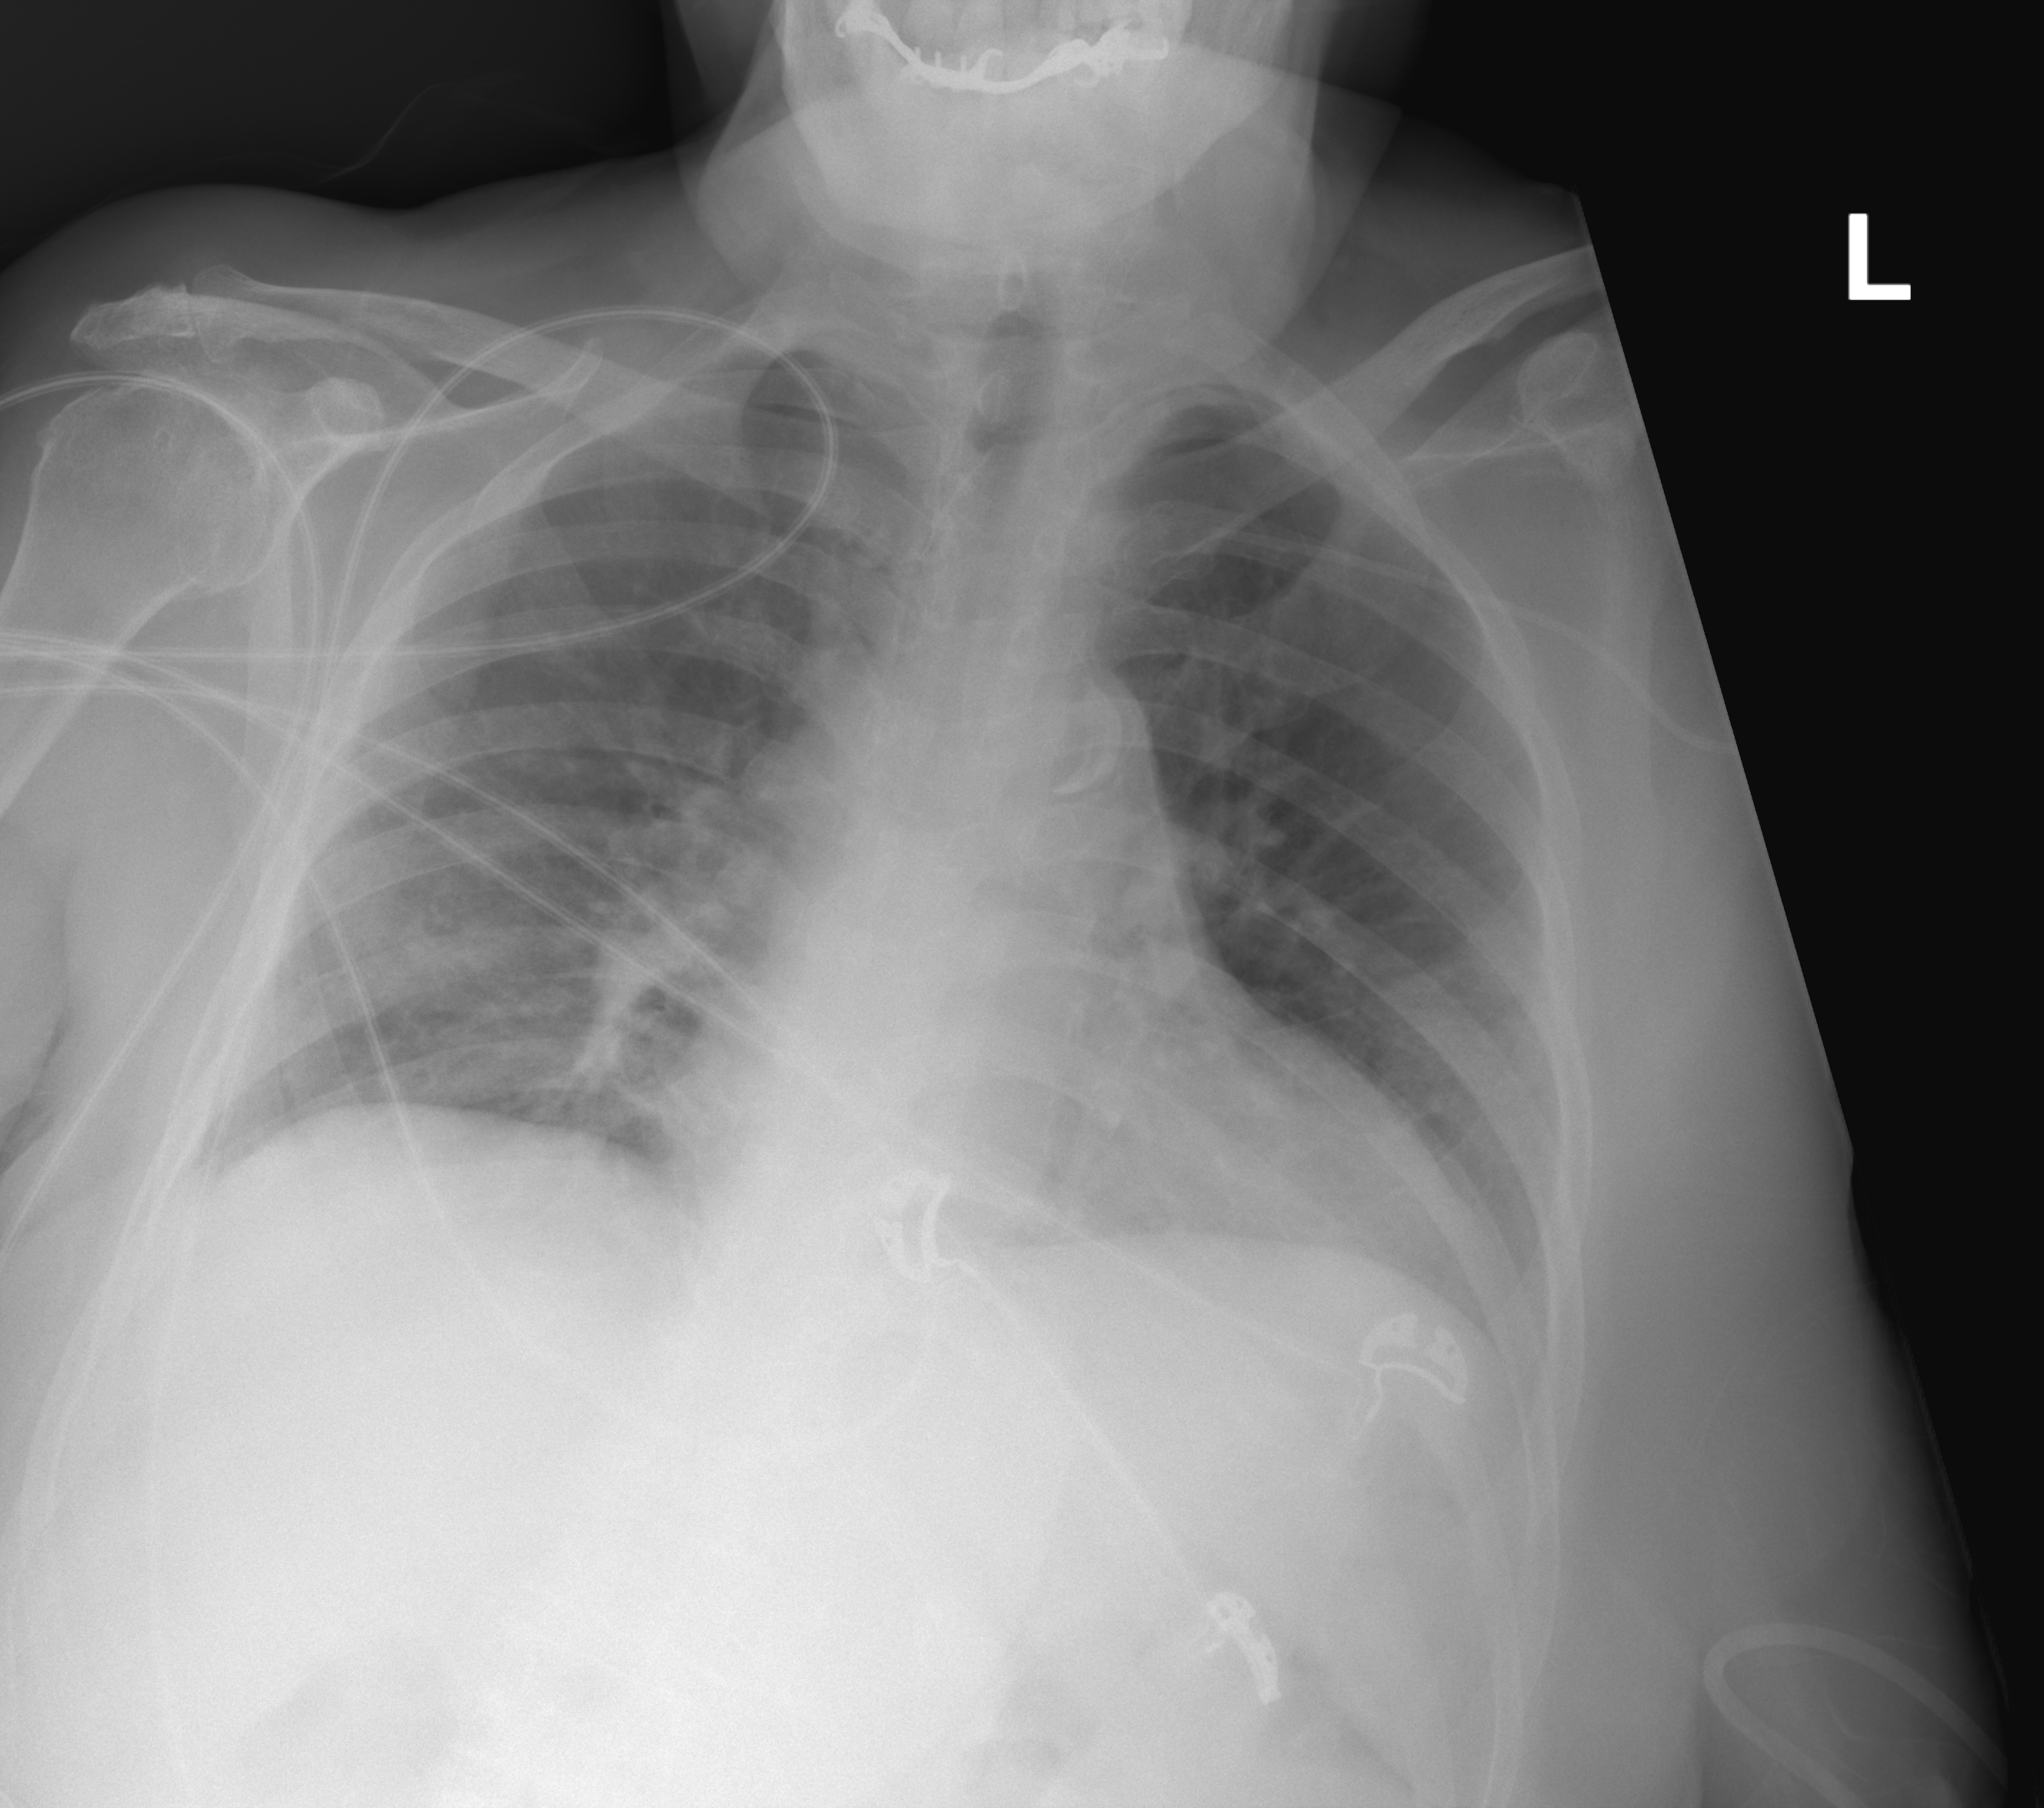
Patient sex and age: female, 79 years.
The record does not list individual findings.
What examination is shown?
This is a chest radiograph in the anteroposterior (AP) projection.
The patient's COVID-19 swab test came back positive.
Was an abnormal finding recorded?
Yes. An abnormal finding was recorded.